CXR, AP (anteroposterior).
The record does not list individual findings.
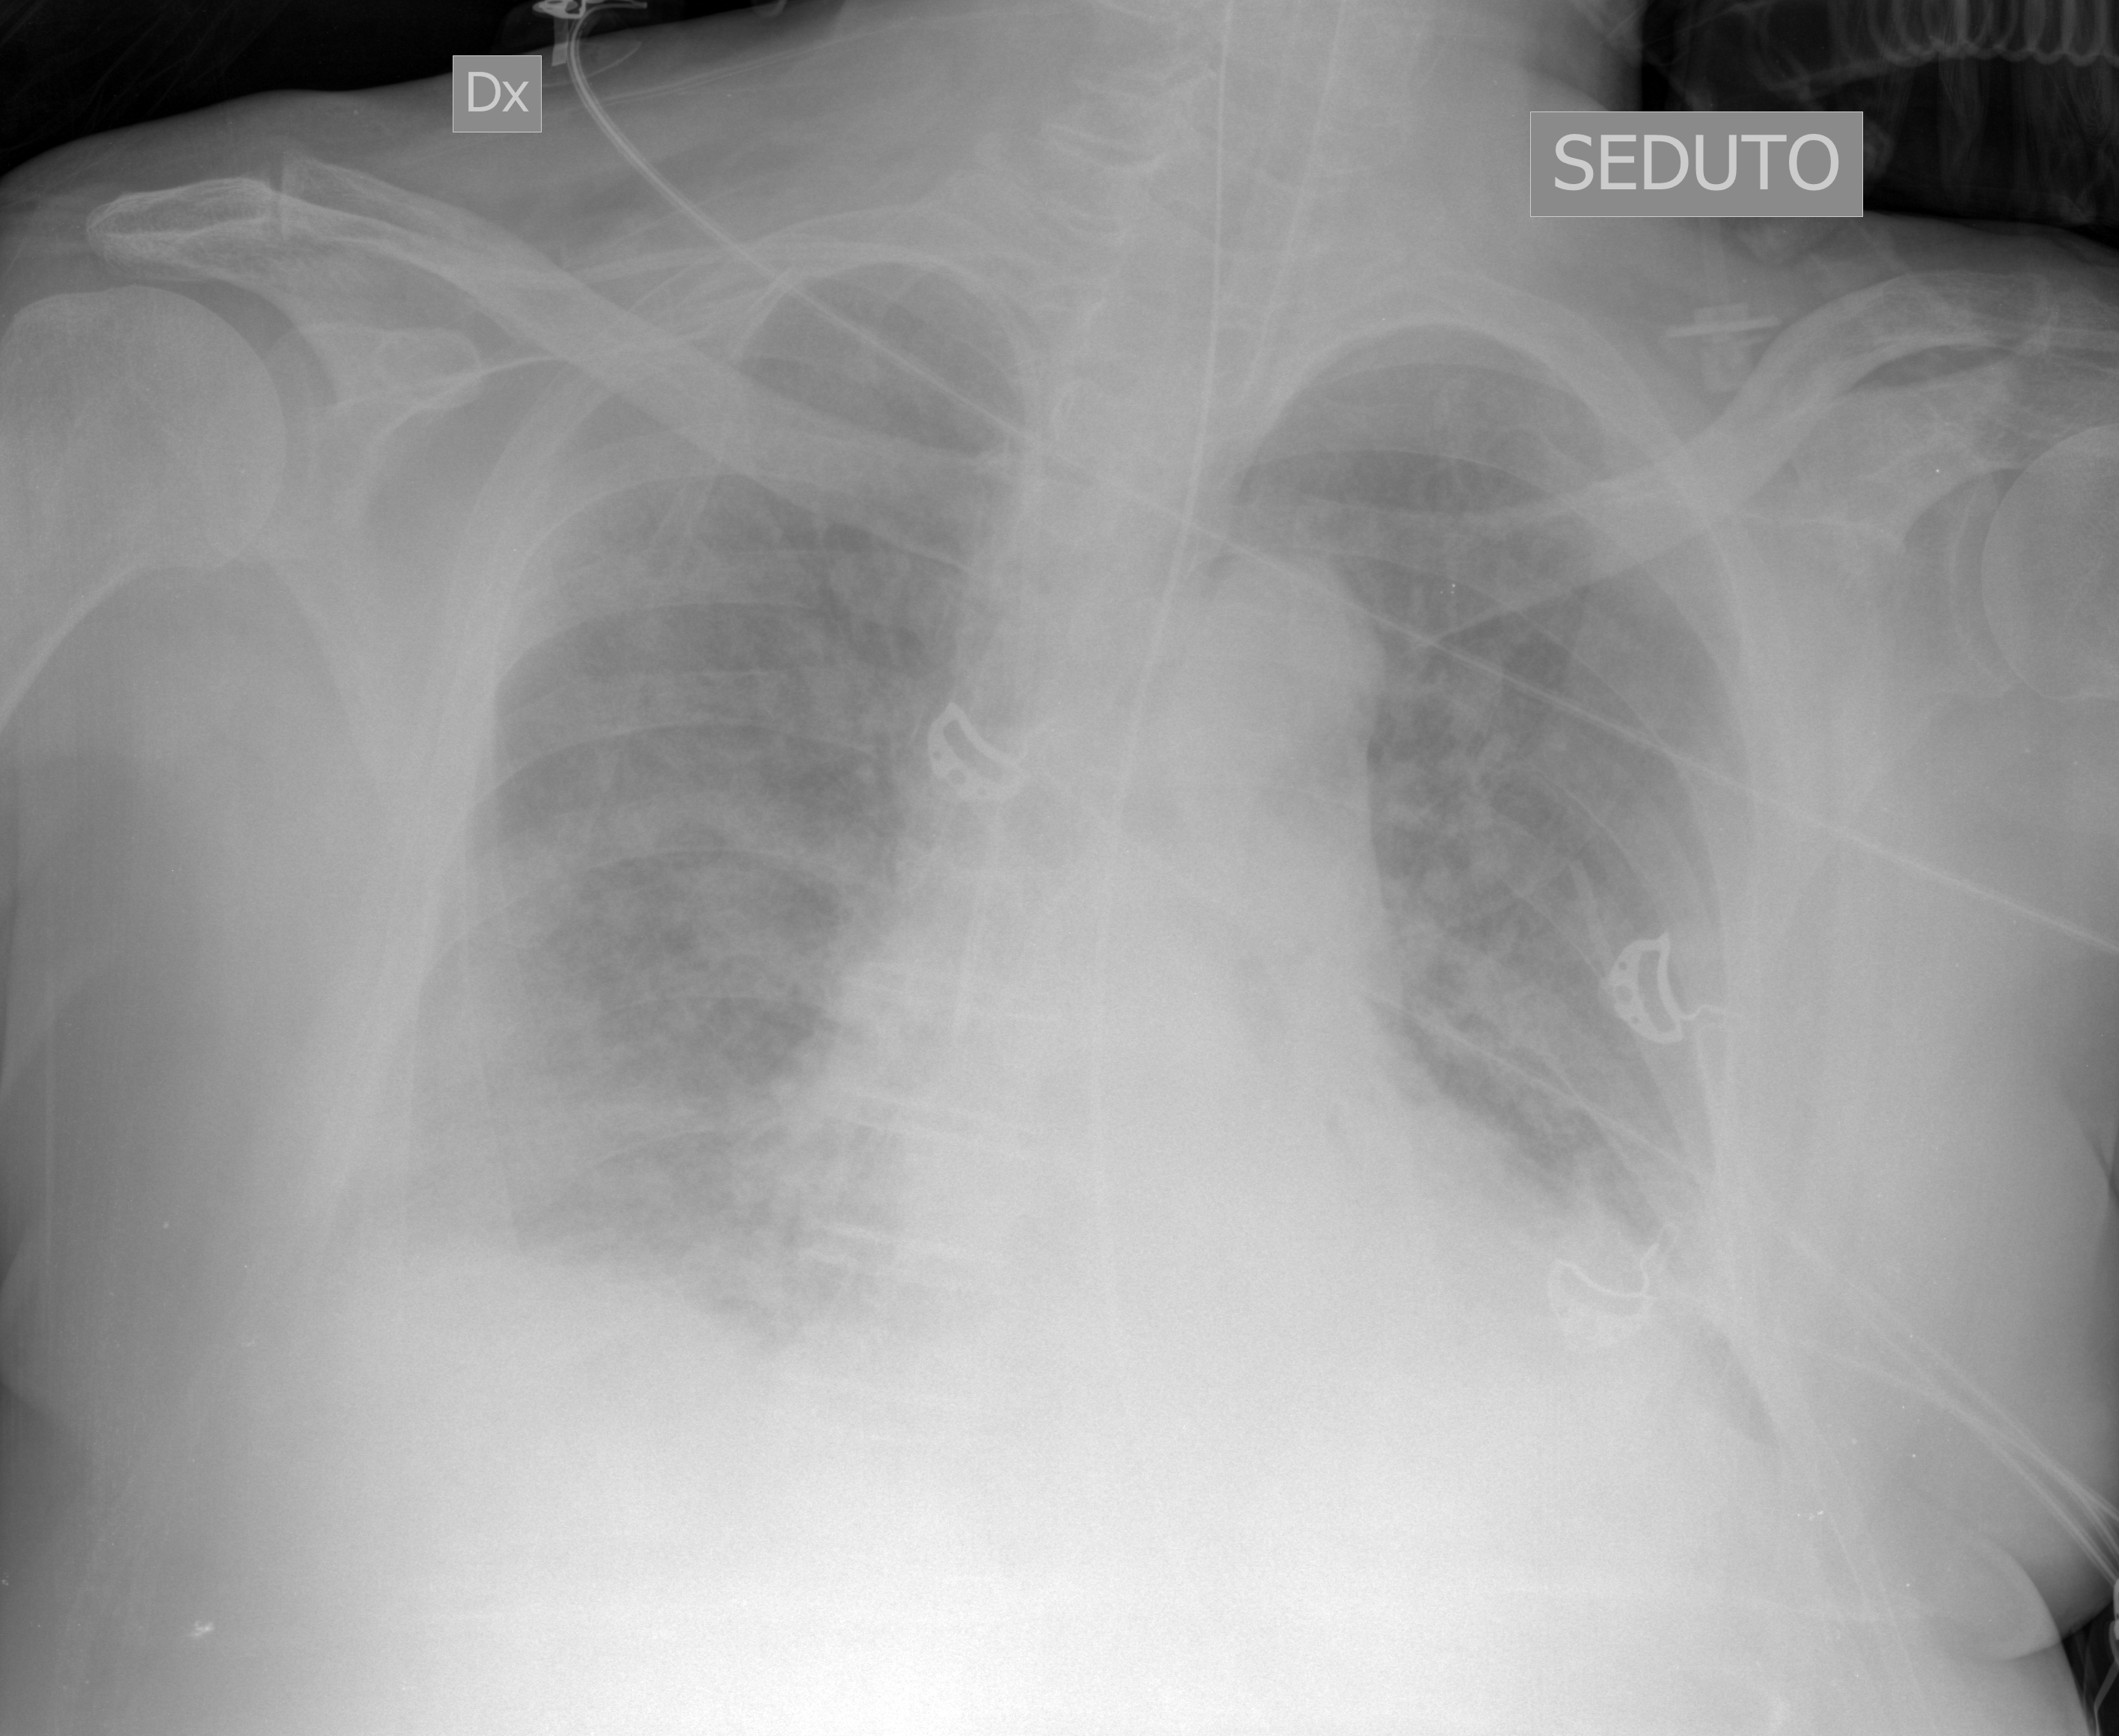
COVID-19 swab: positive (virus detected)